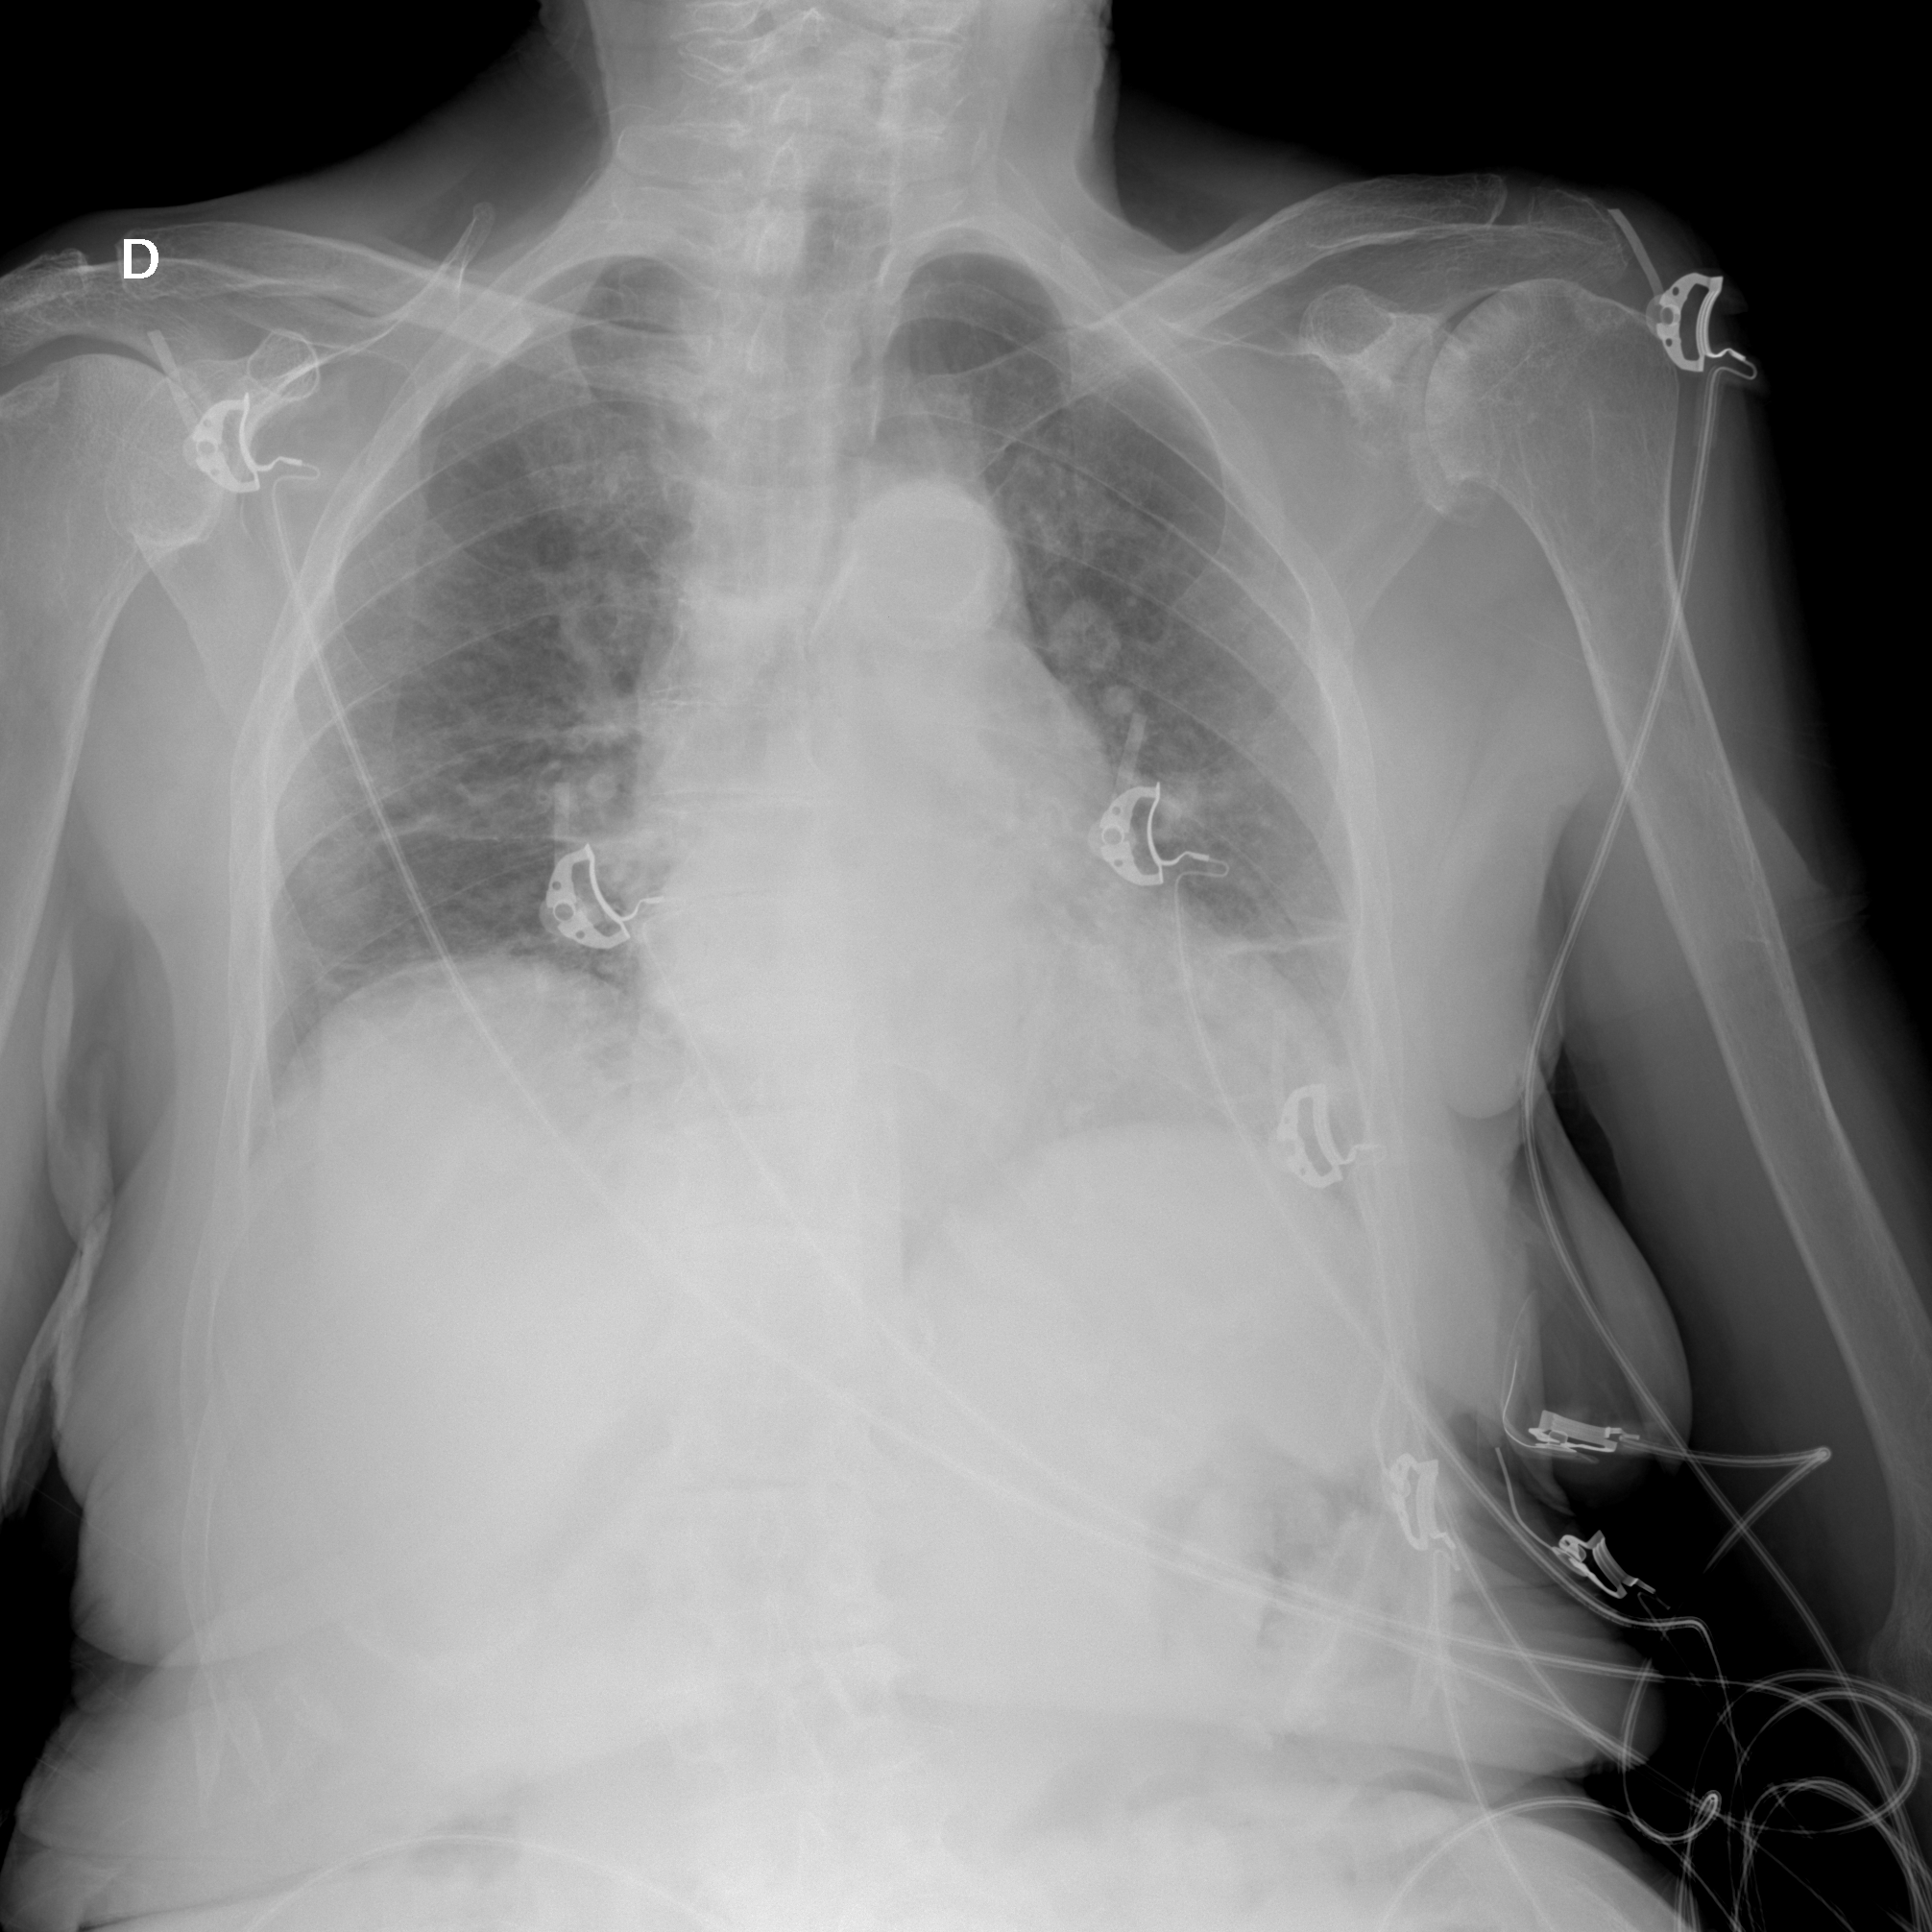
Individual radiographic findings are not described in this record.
Radiograph of the thorax, AP (anteroposterior) projection.
The patient tested negative for COVID-19 on a nasopharyngeal swab.
At least one radiological finding was recorded.